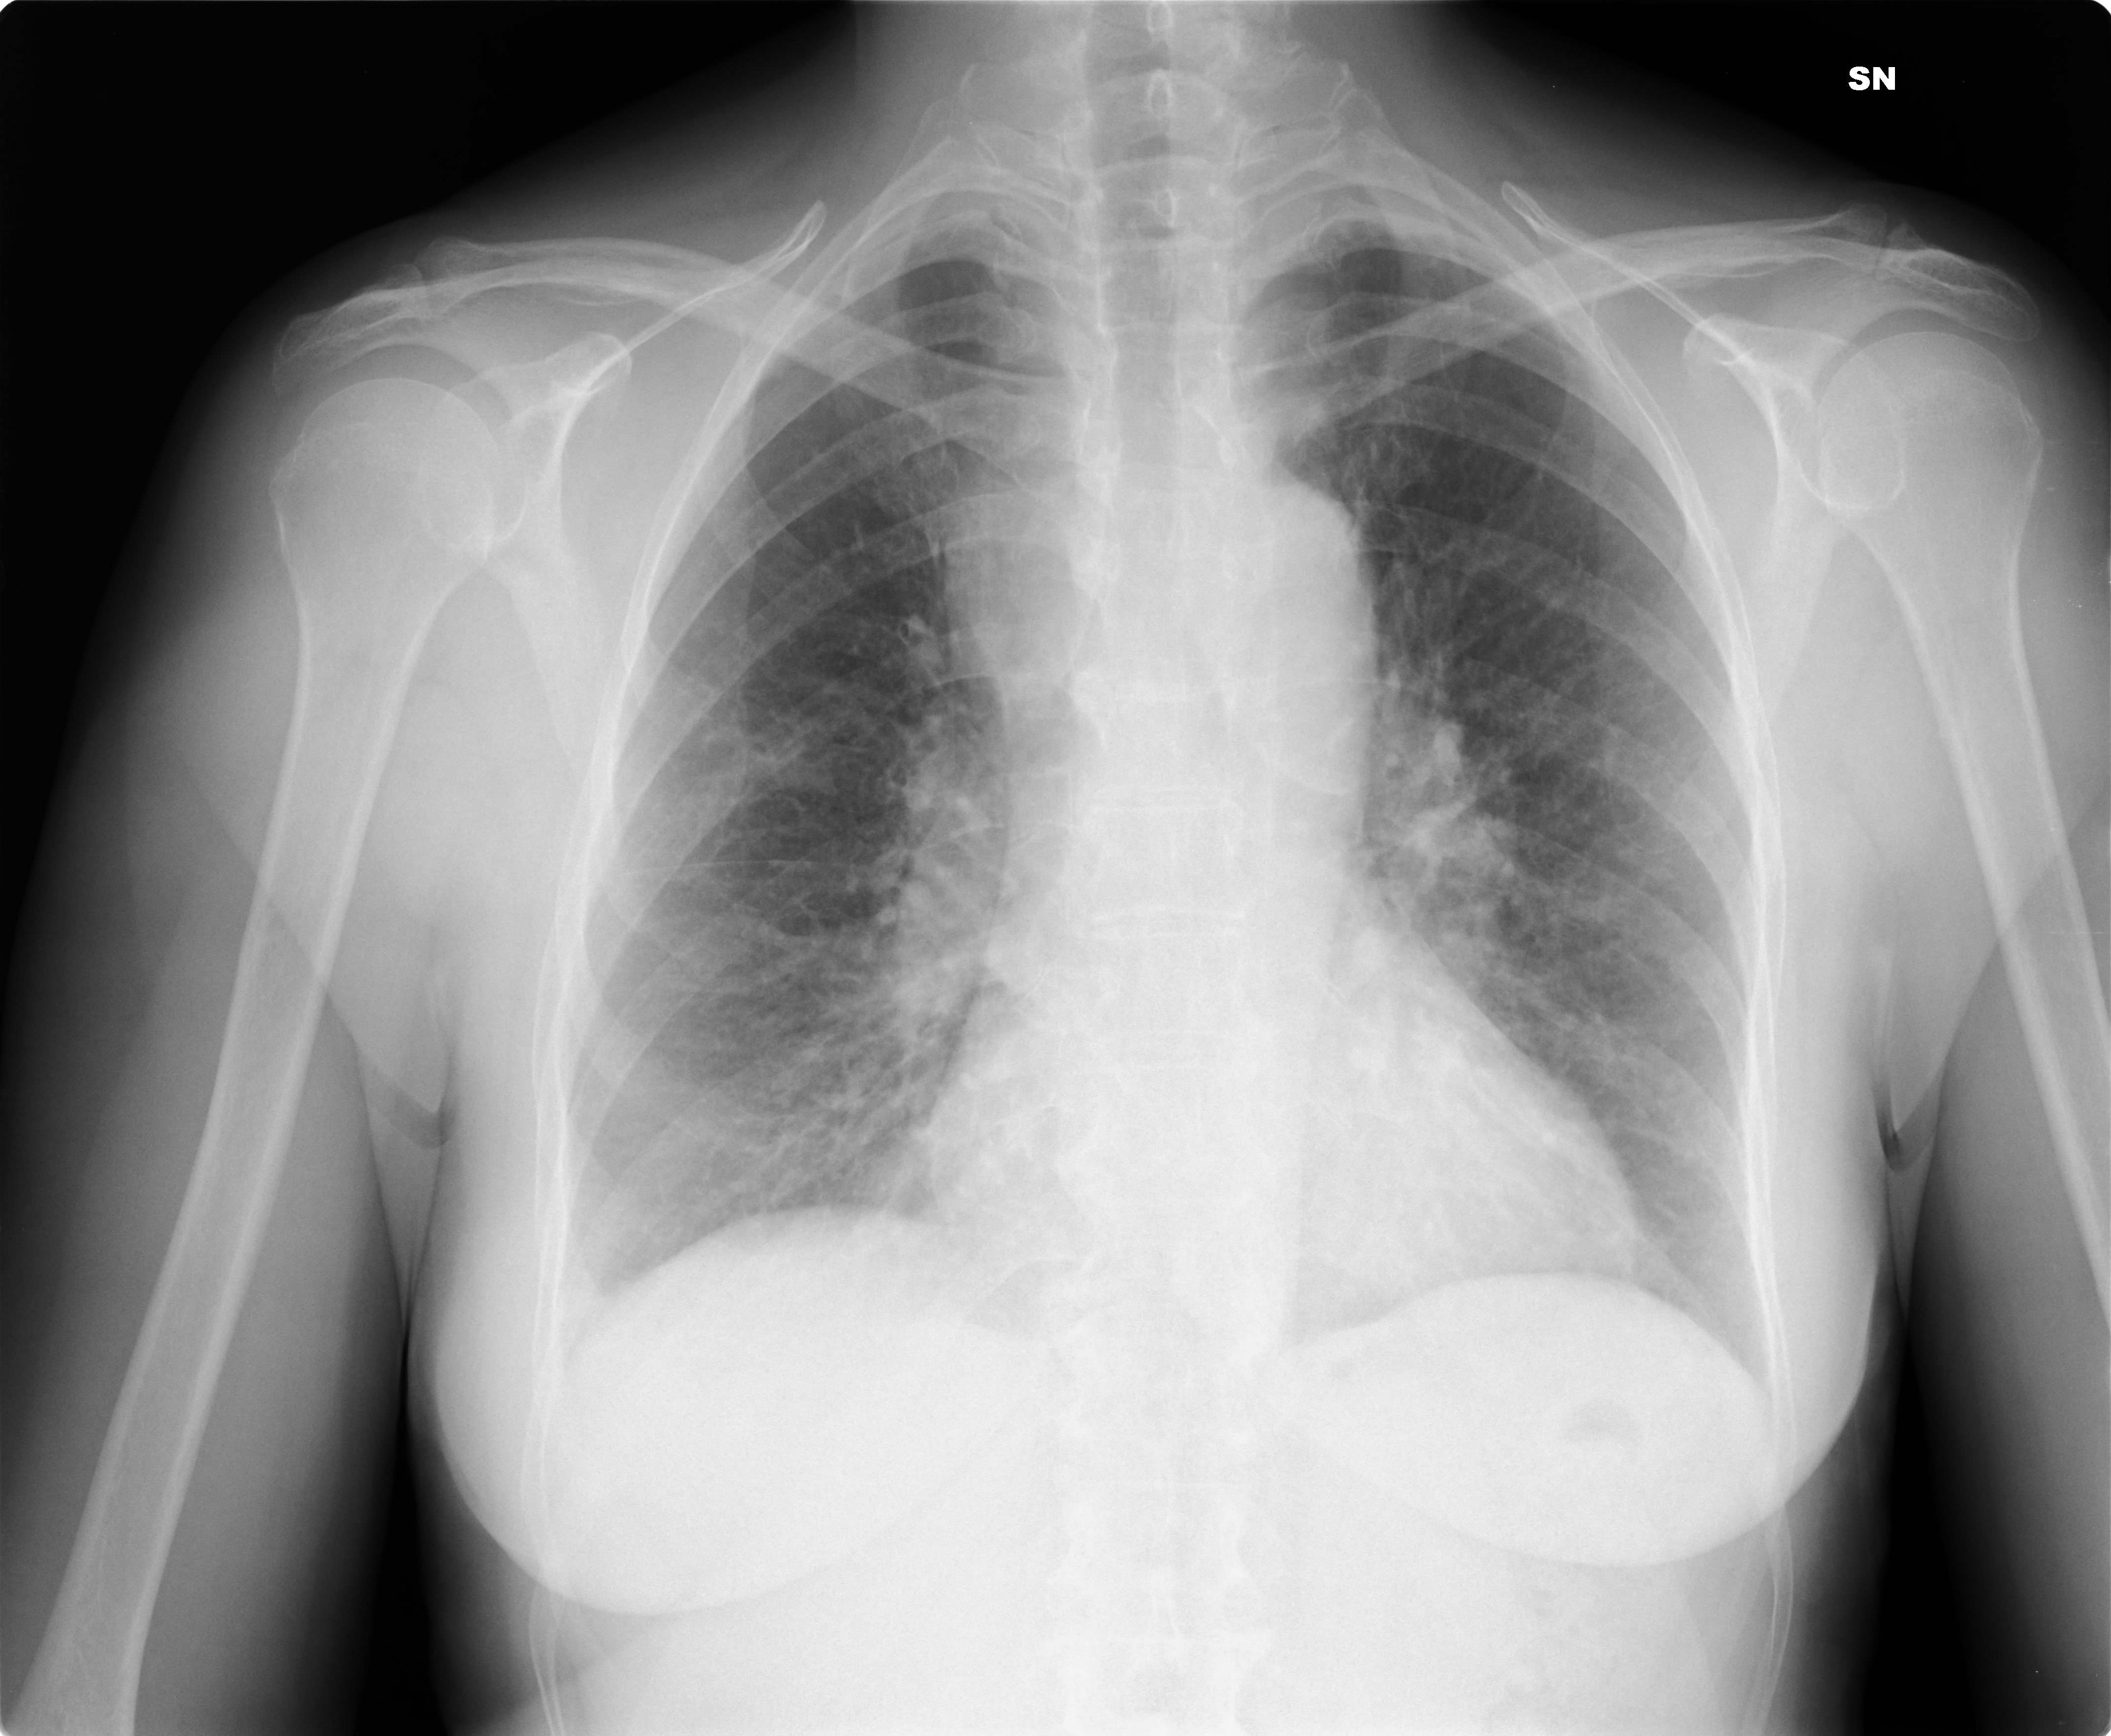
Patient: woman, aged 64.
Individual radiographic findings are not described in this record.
Chest radiograph.
The patient tested negative for COVID-19 on a nasopharyngeal swab.
Radiologists classed the examination as showing a radiological finding.